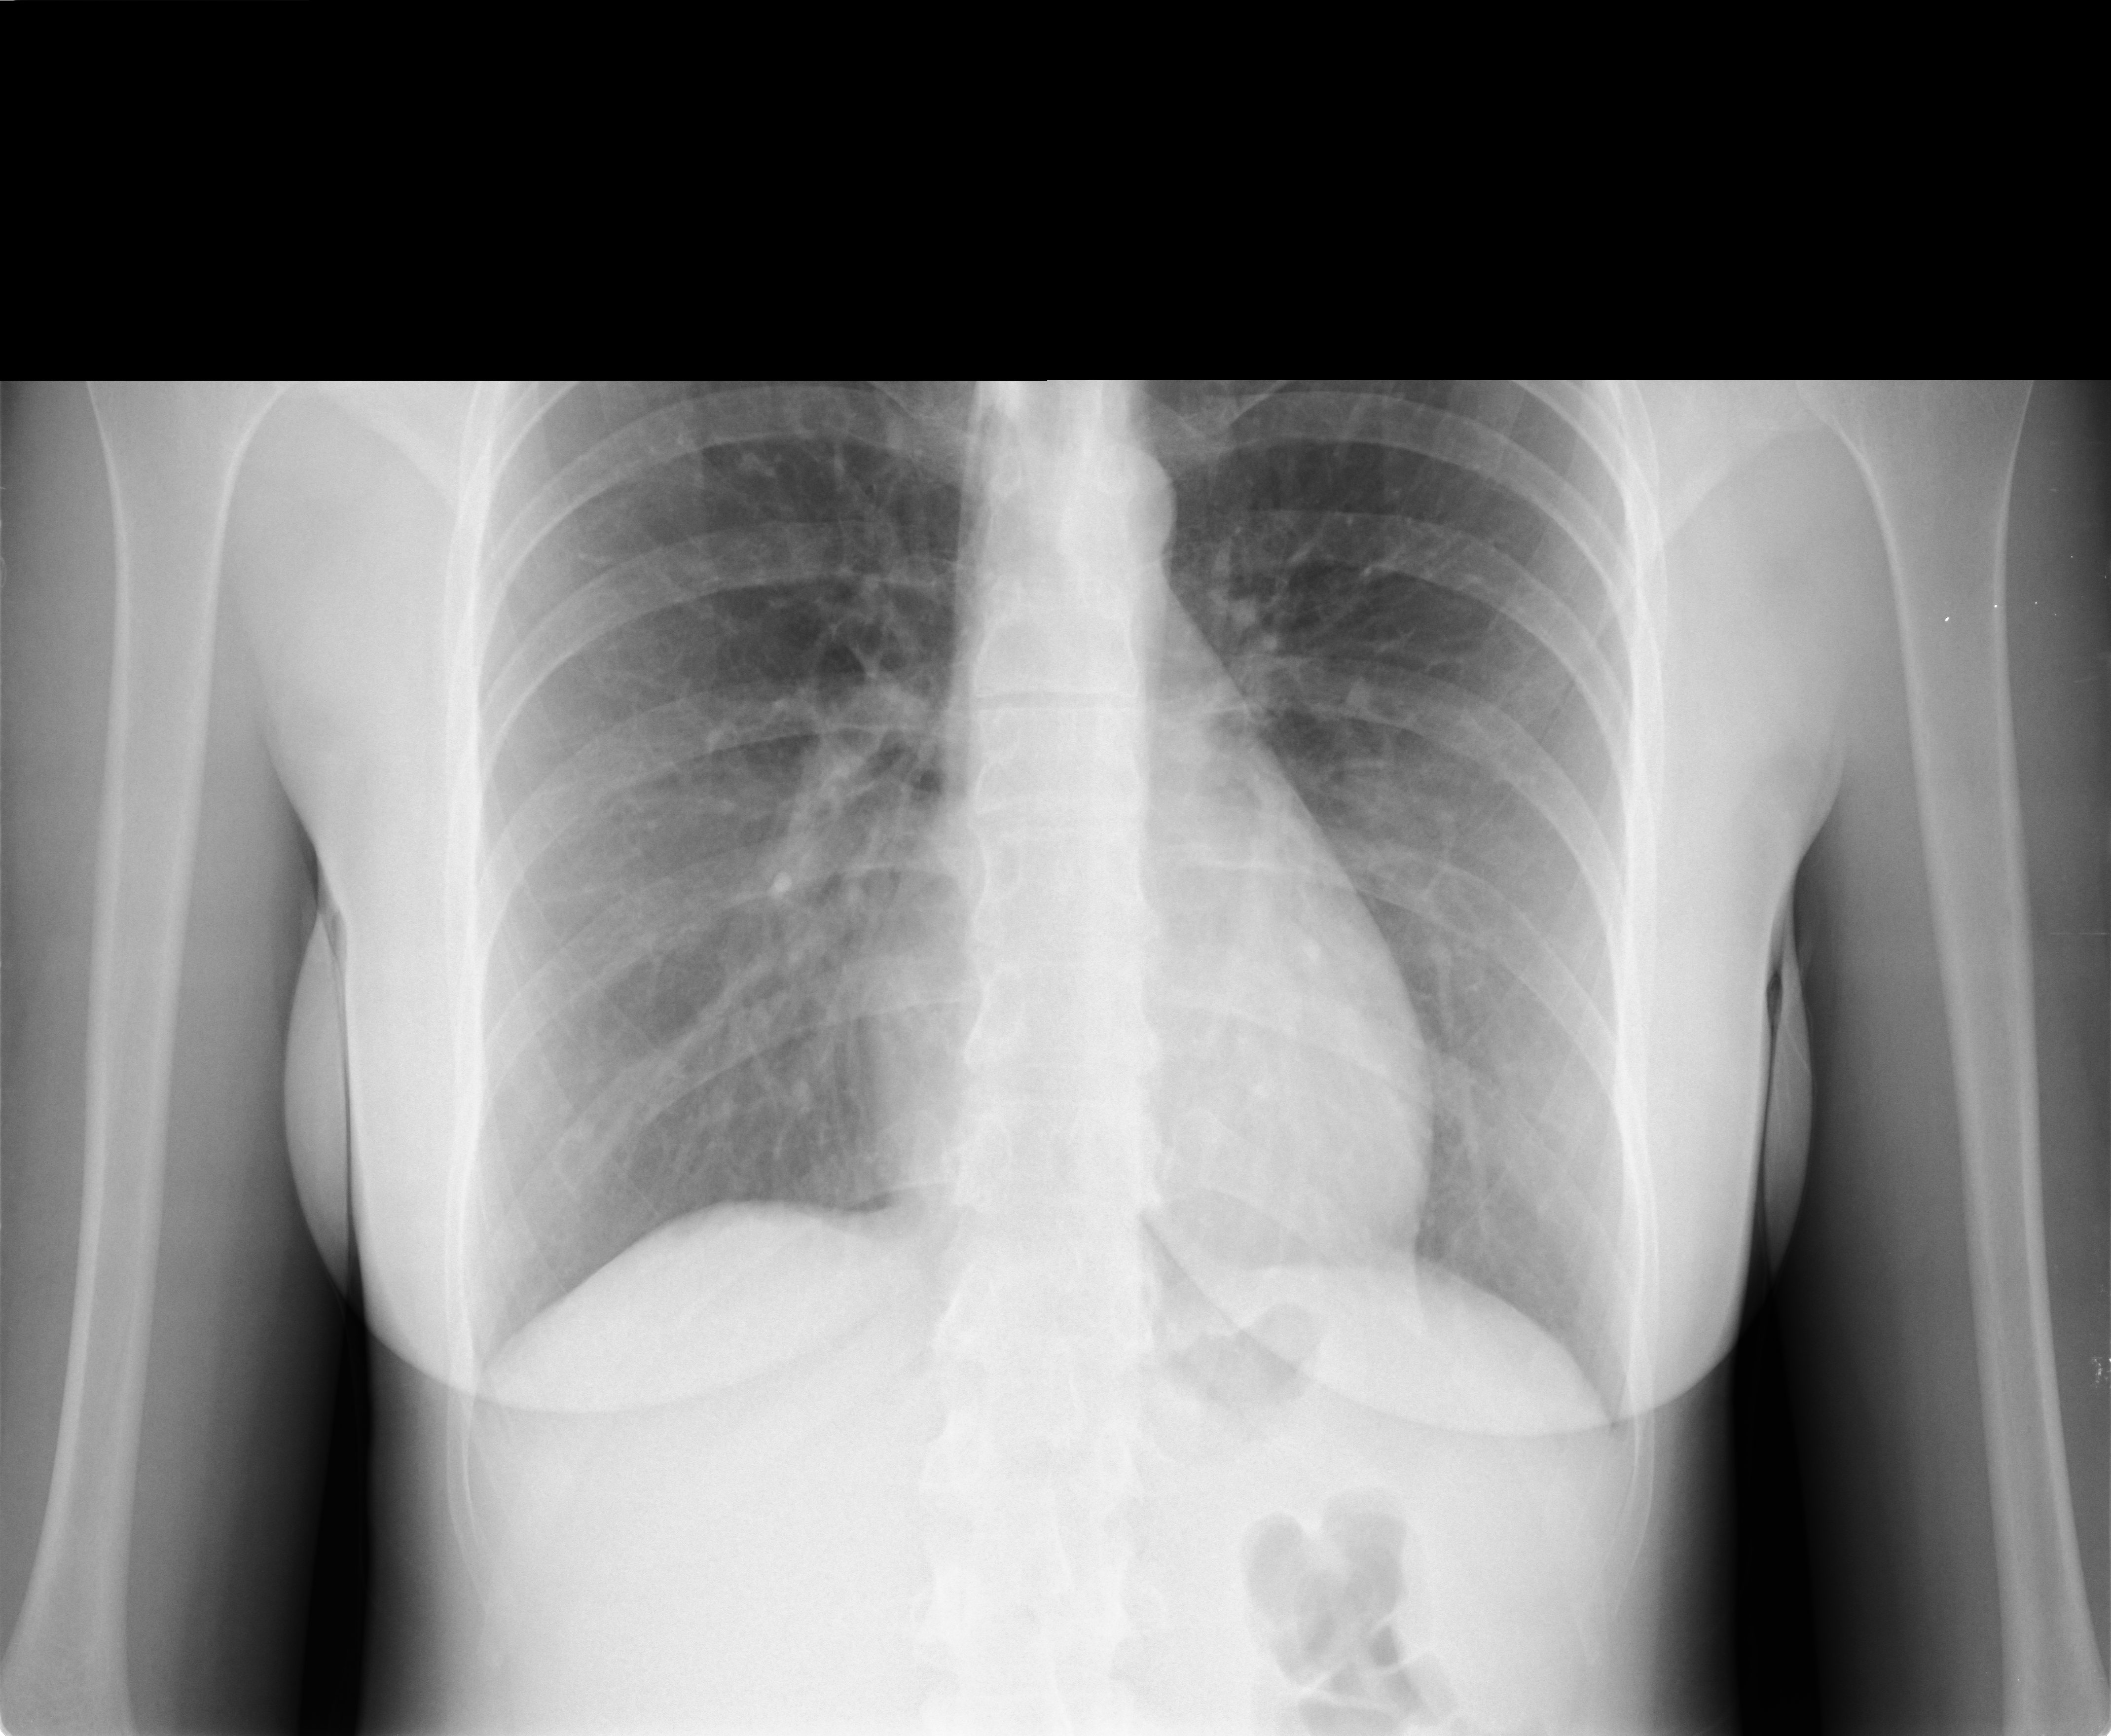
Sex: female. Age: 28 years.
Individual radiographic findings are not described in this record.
Chest radiograph.
LABORATORY (SARS-CoV-2, nasopharyngeal swab):
Negative.
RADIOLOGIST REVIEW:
No apparent lung abnormality.